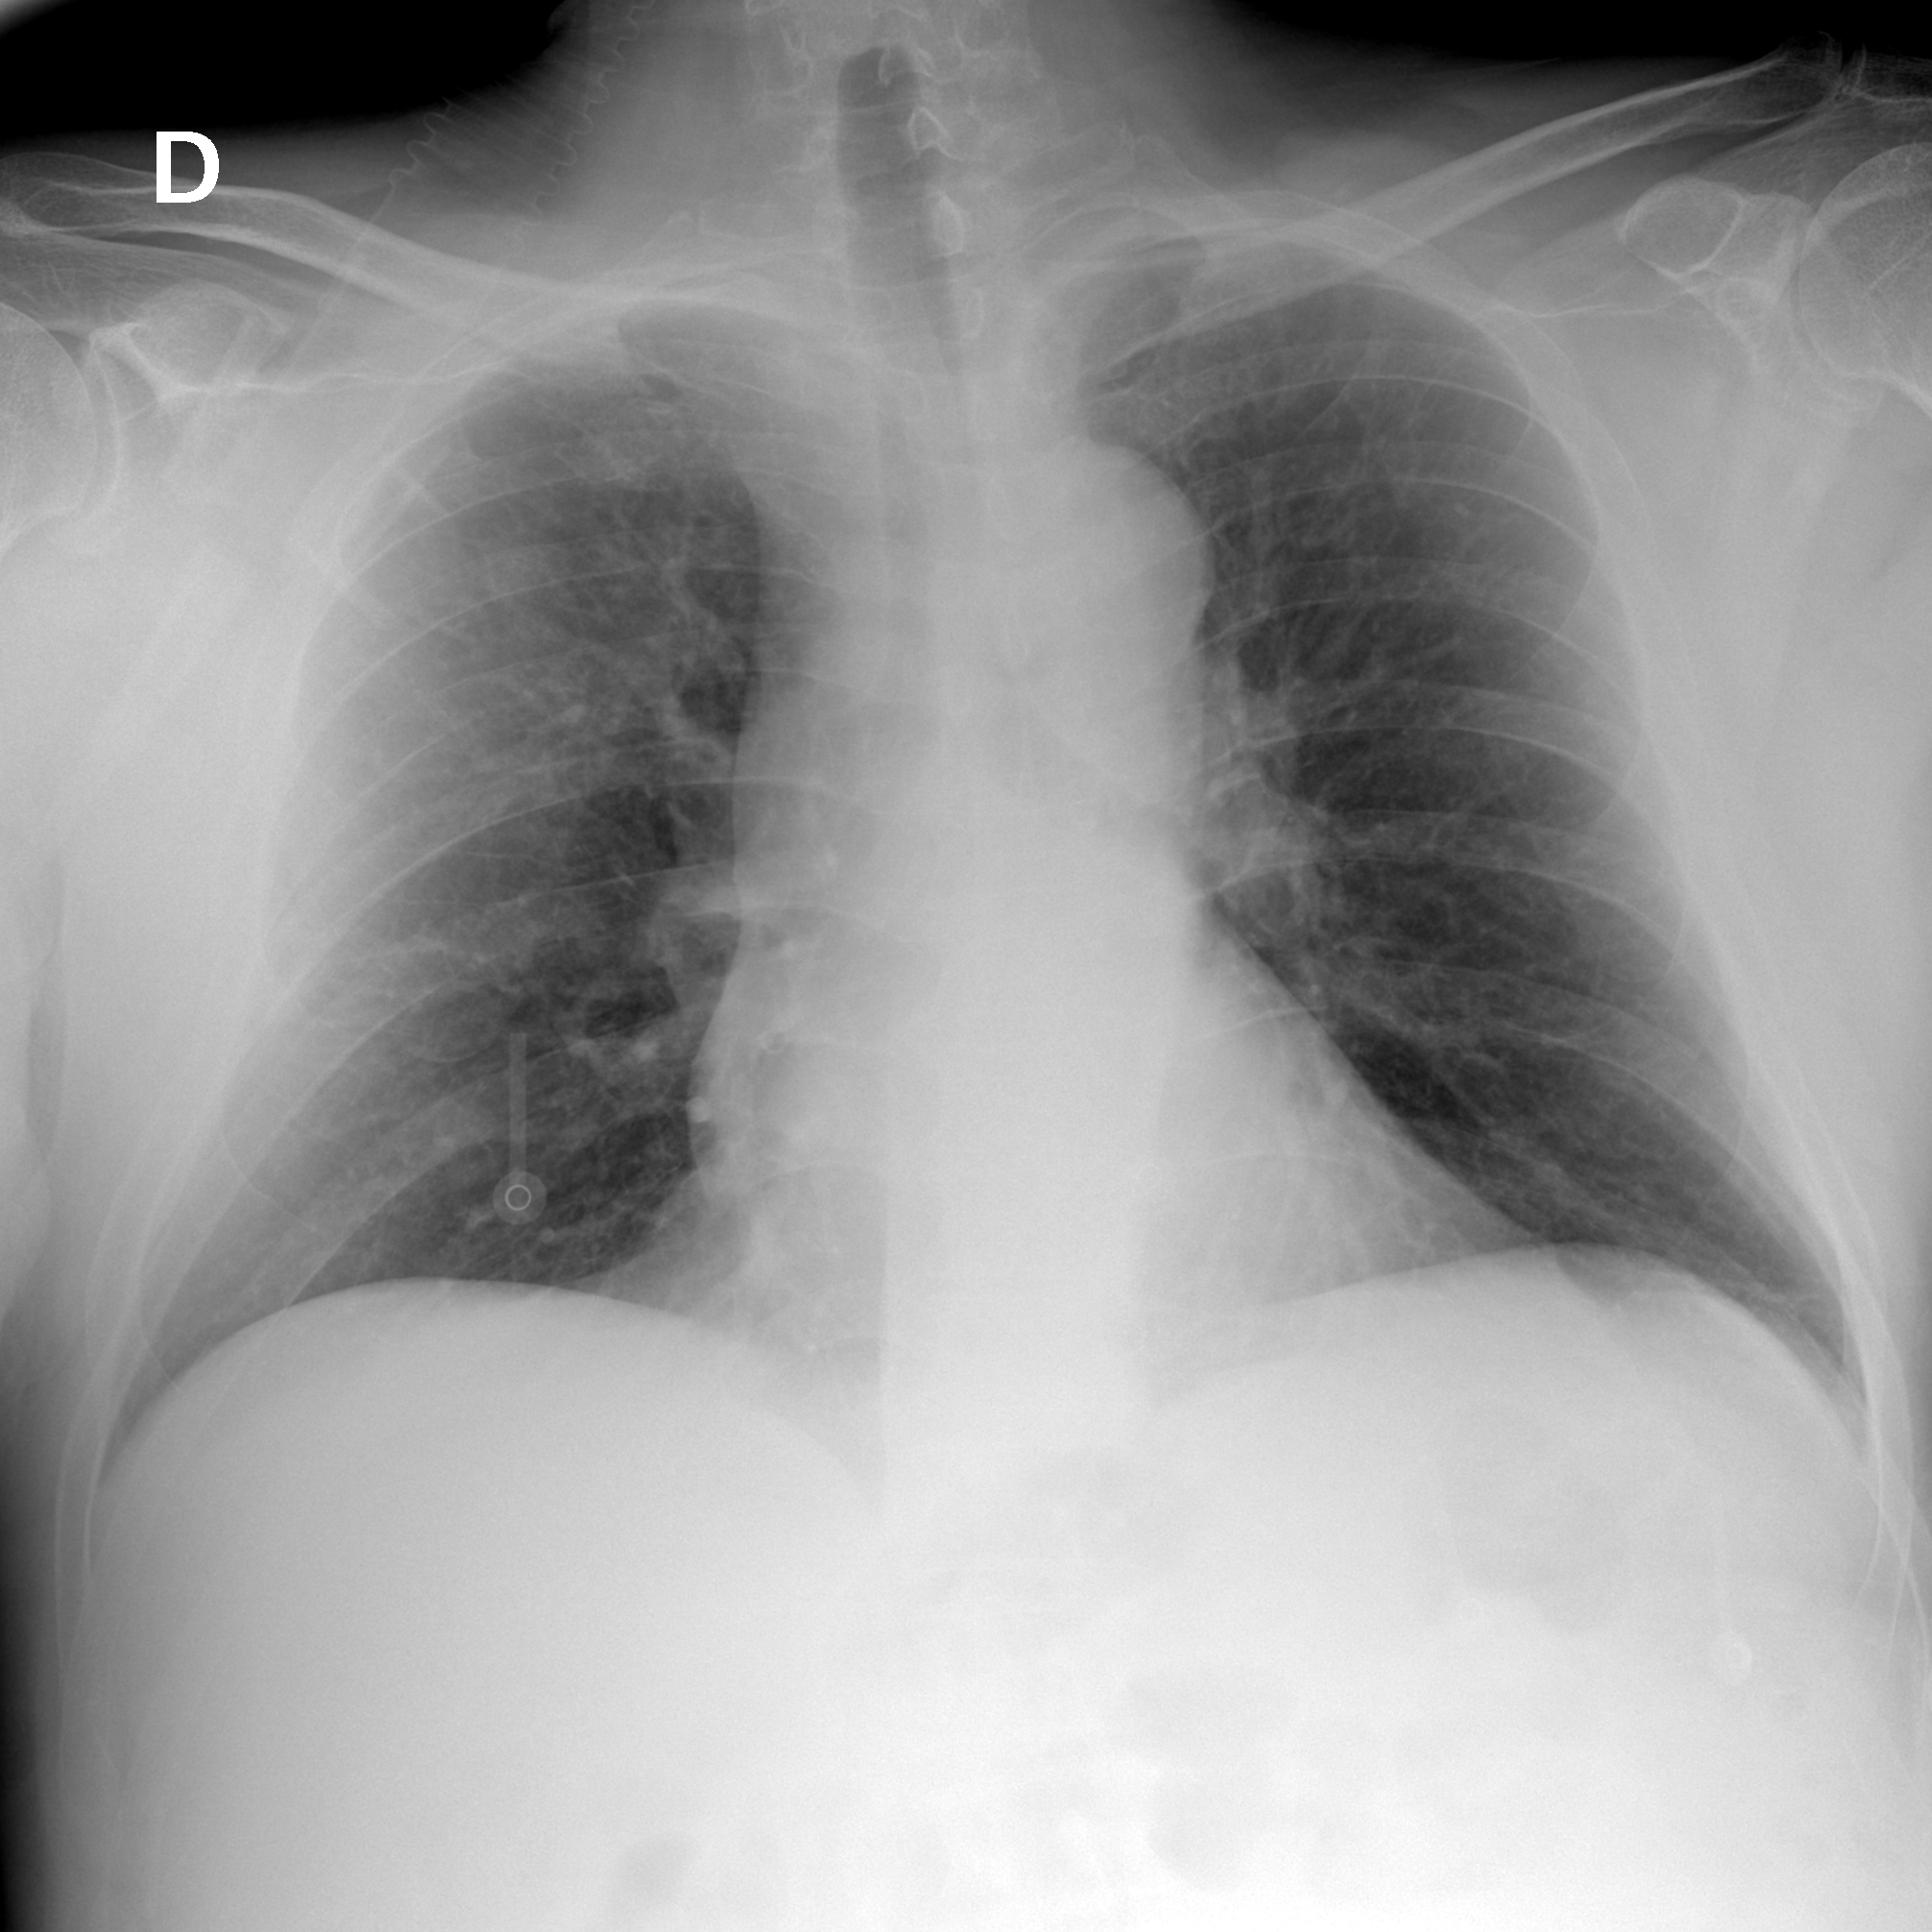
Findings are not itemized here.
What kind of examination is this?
Chest radiograph, AP view.
The patient's COVID-19 swab test came back positive.